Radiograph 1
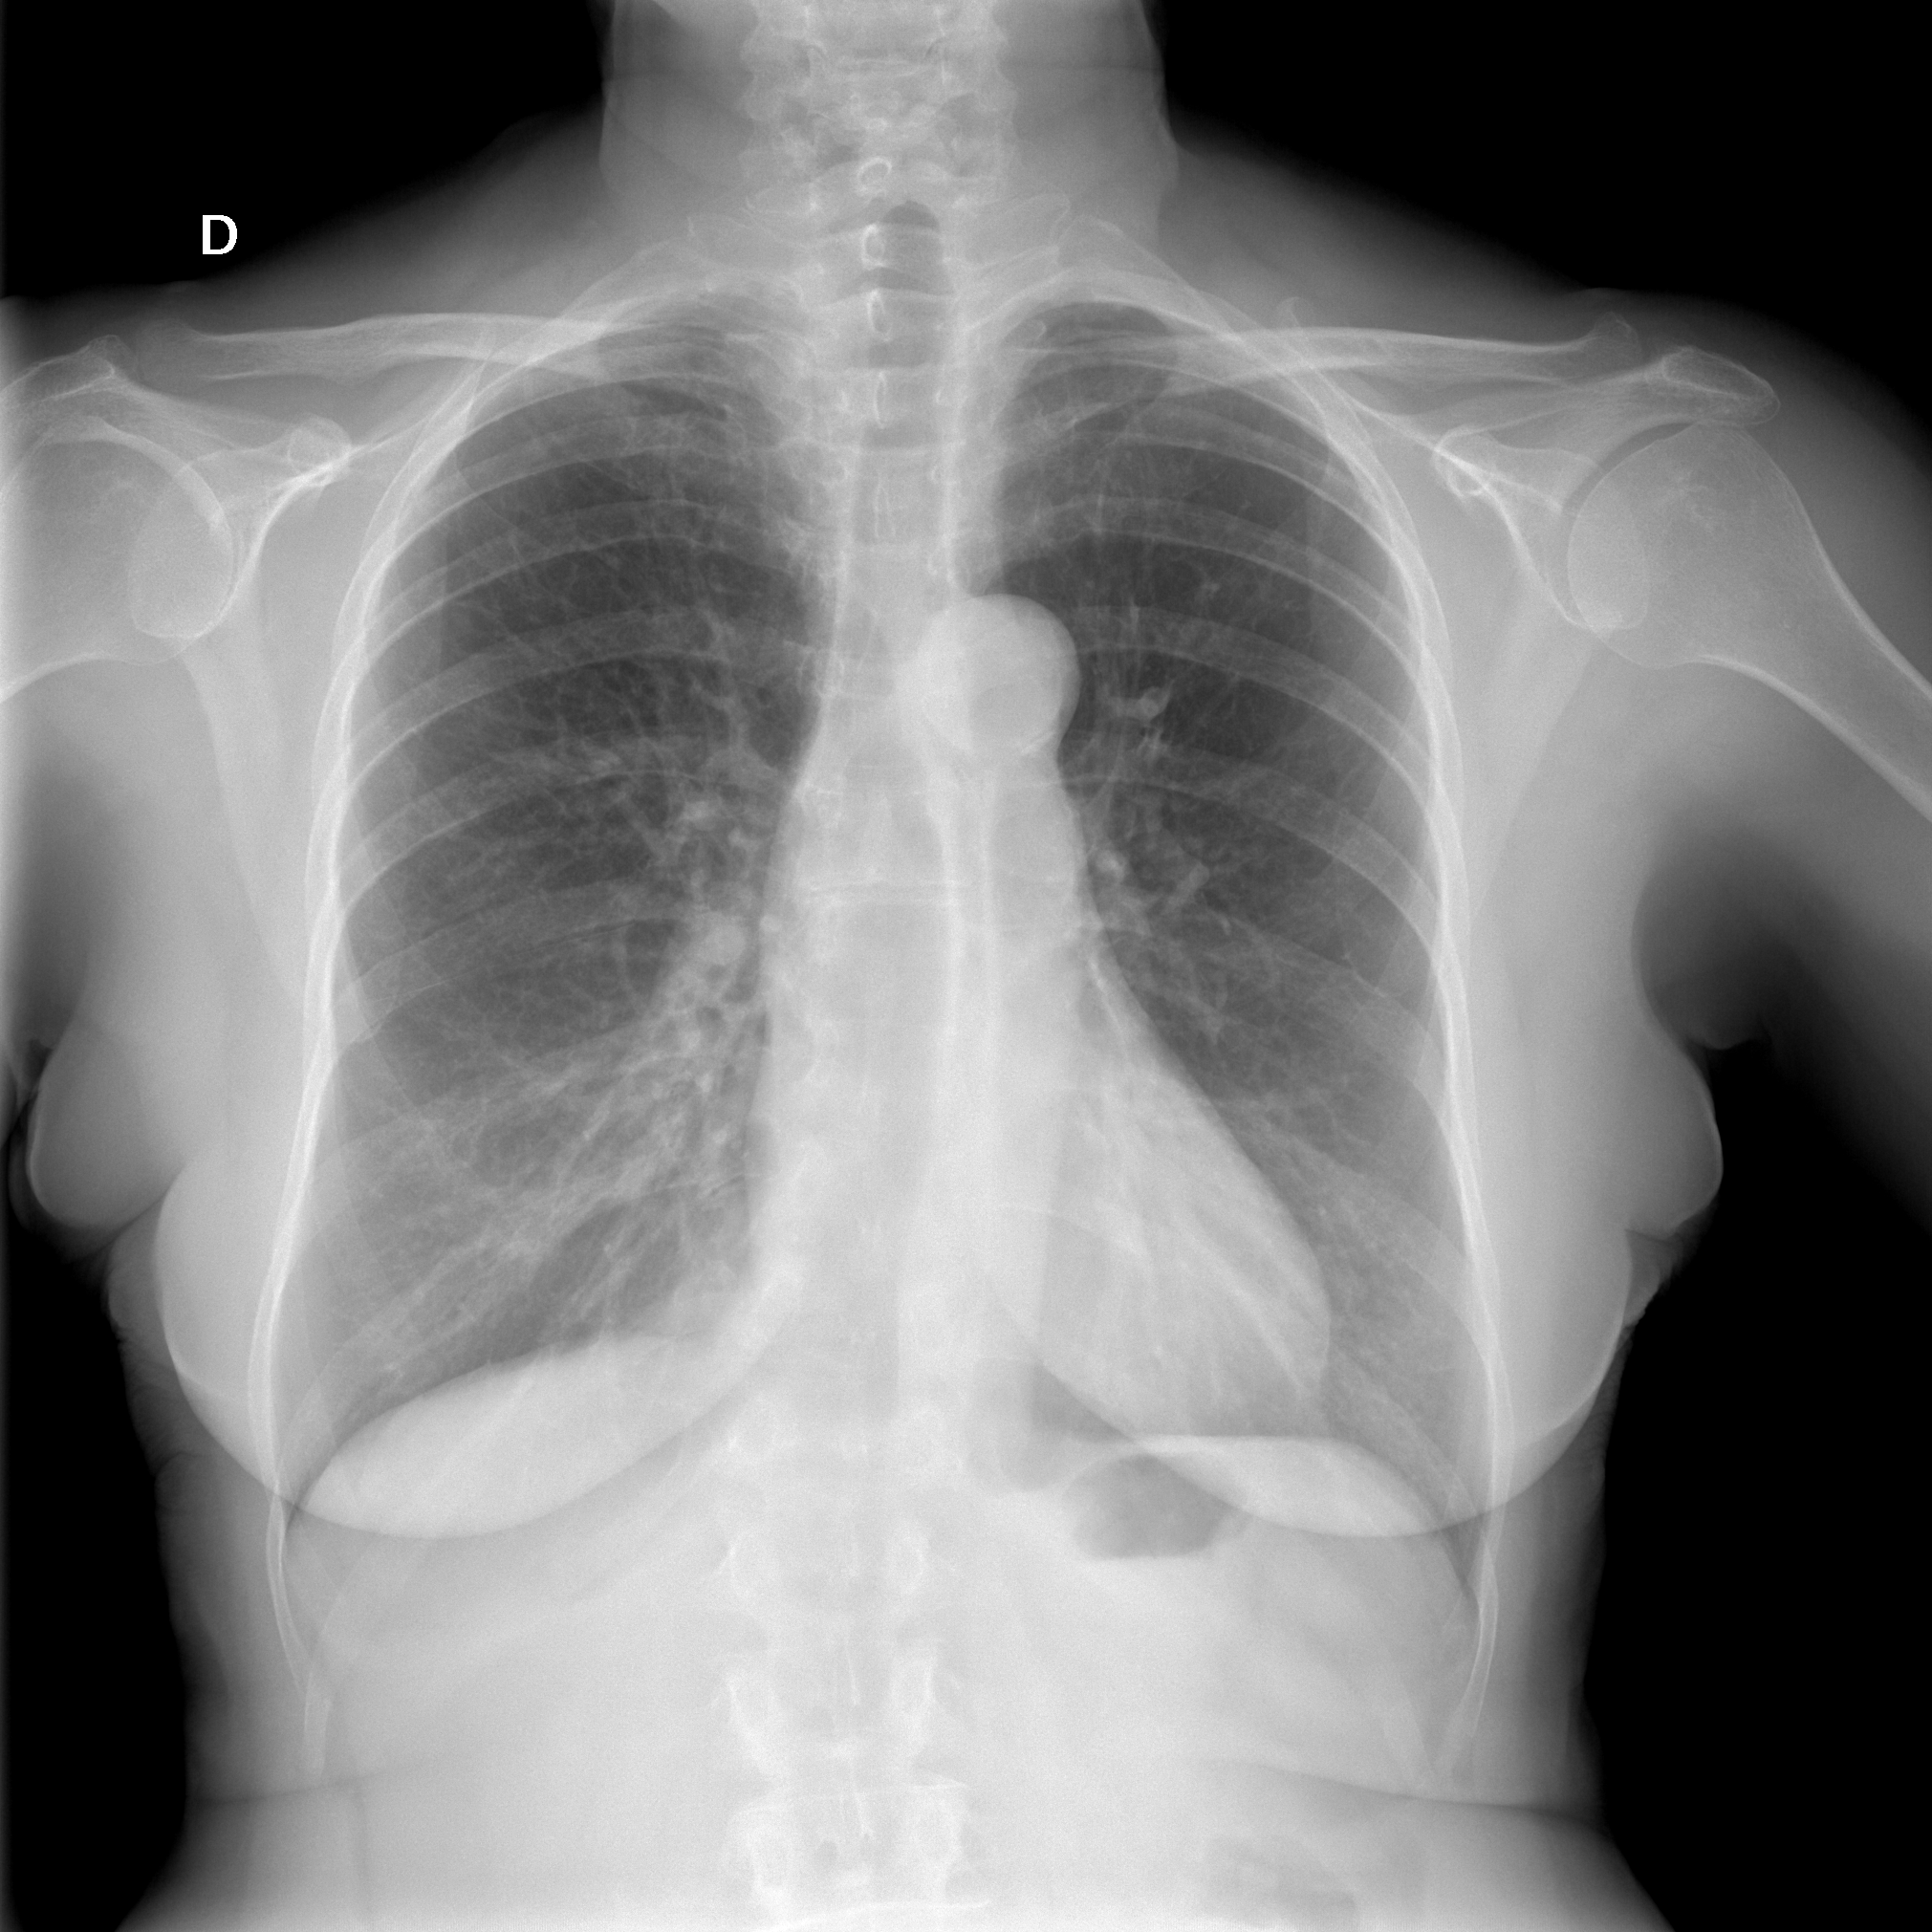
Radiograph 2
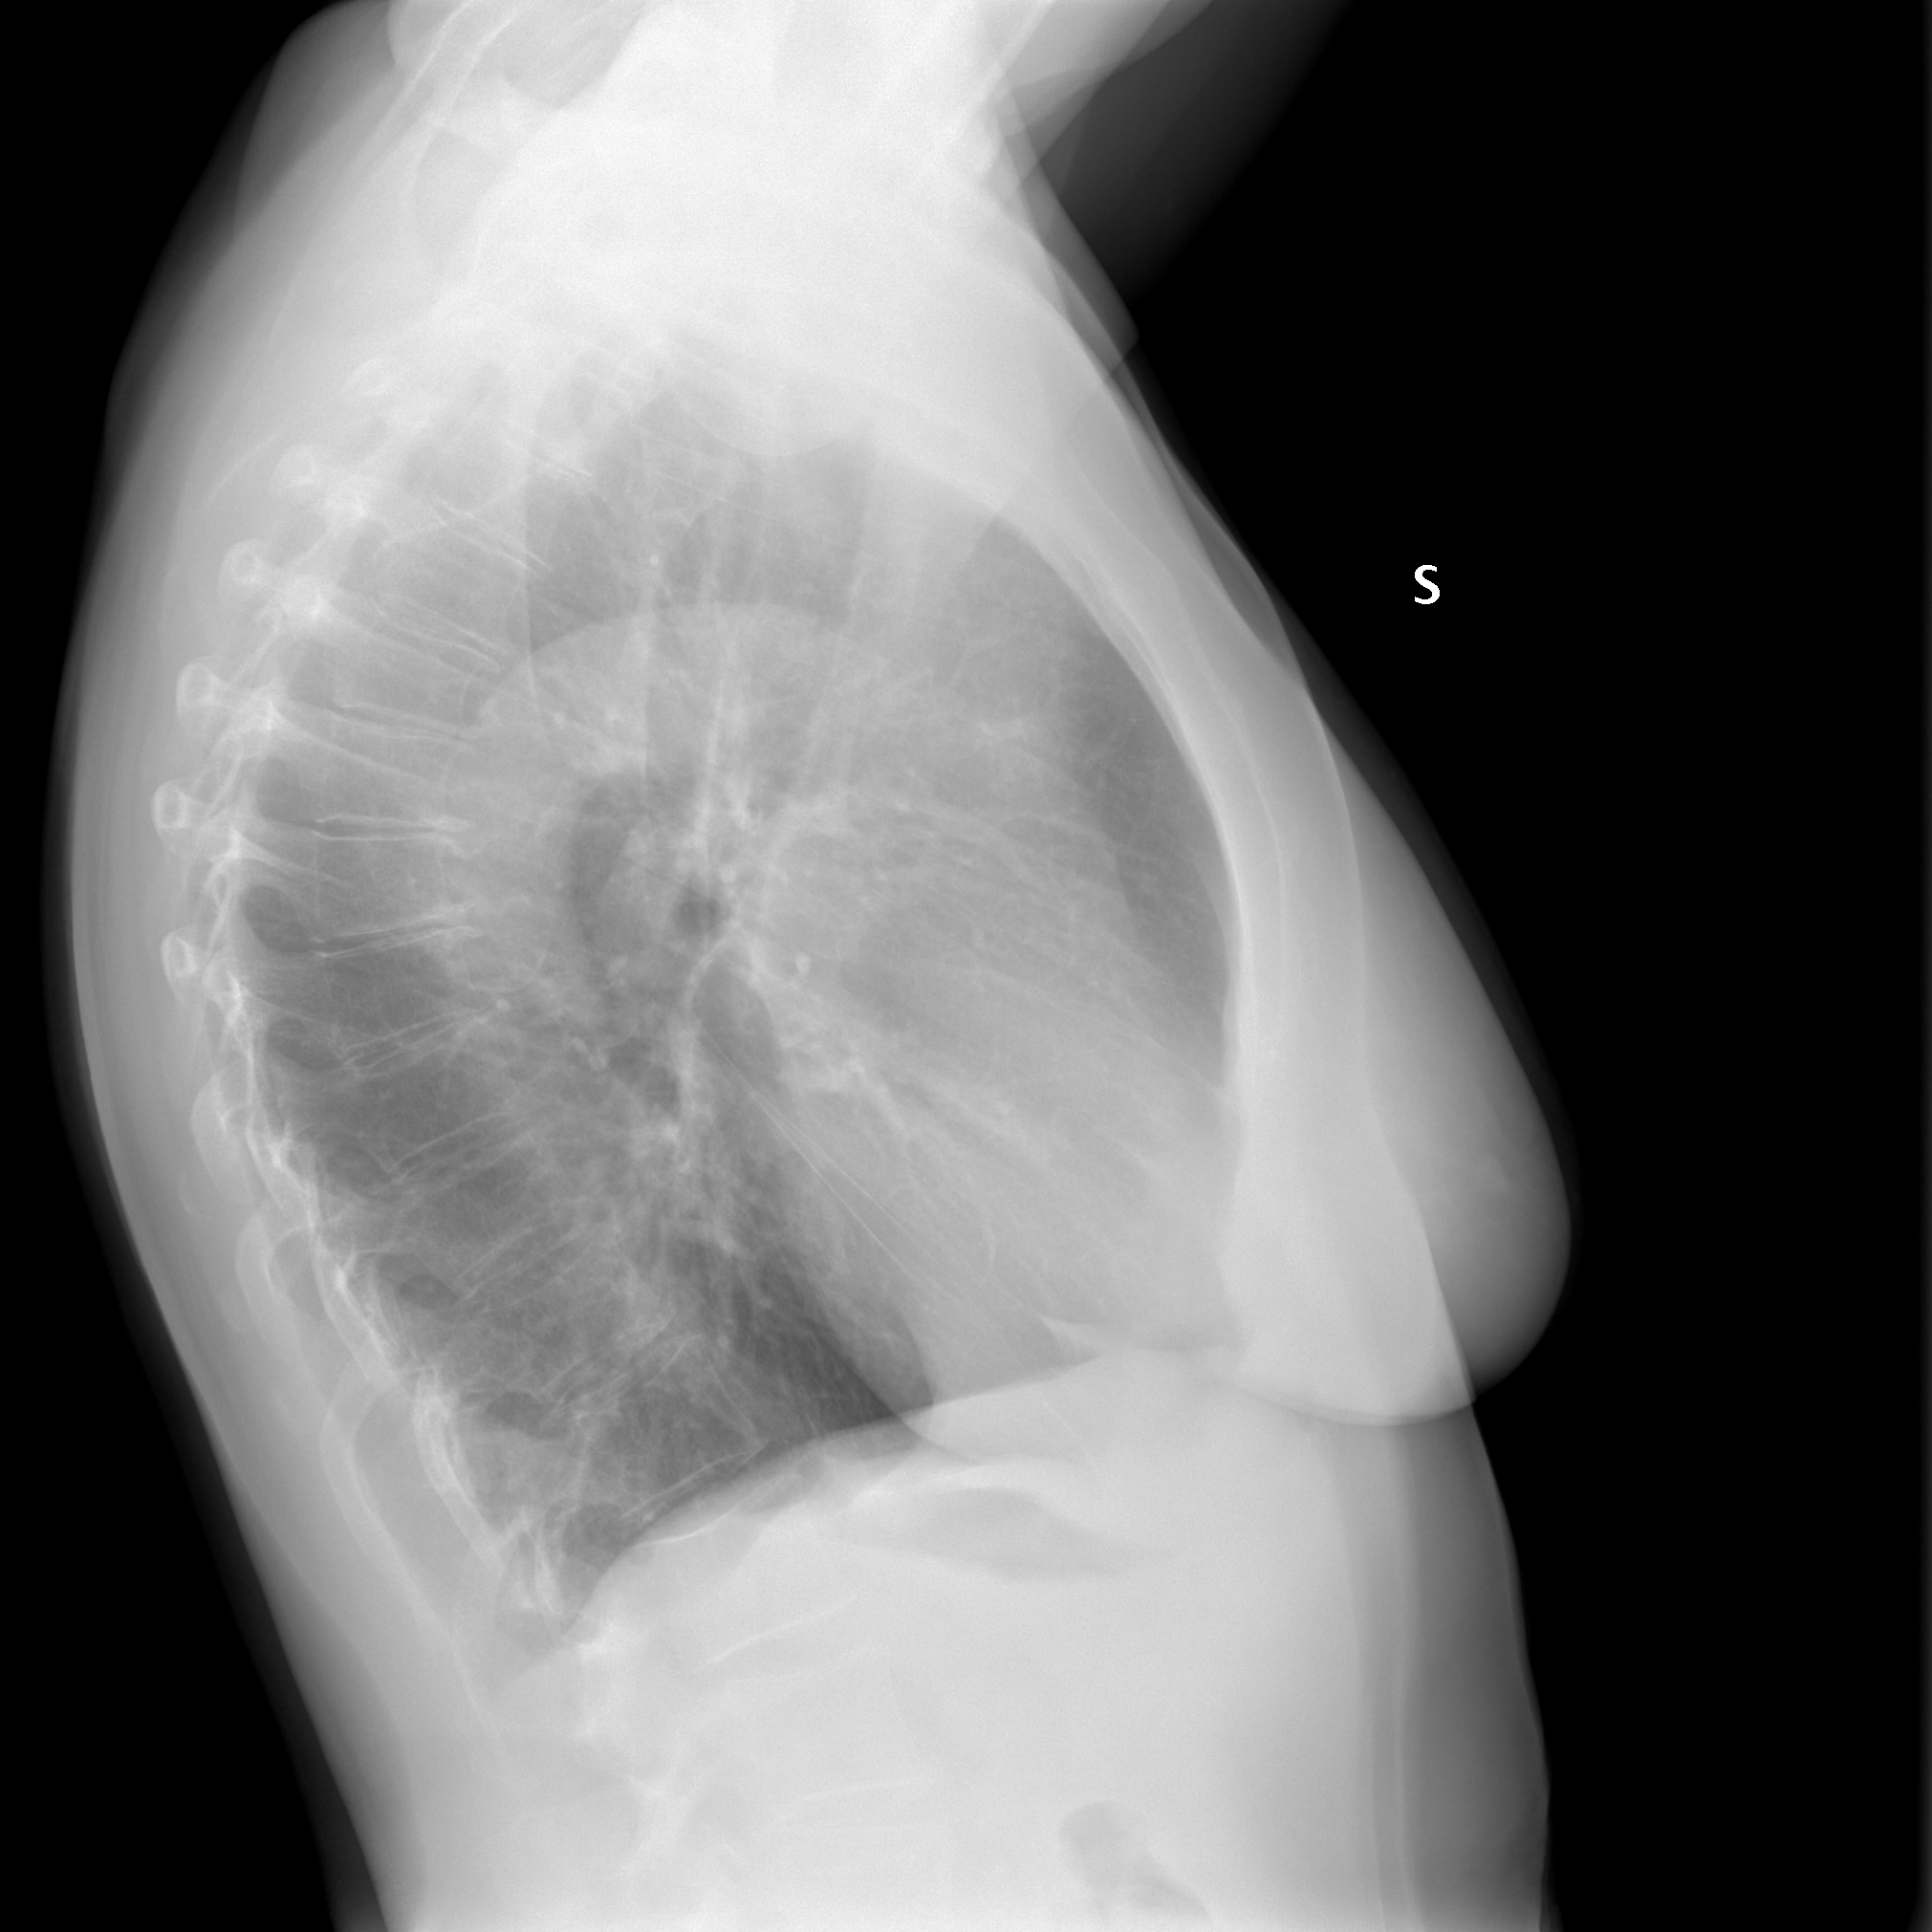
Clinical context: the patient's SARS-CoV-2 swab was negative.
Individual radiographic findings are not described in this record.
{
  "exam": "chest radiograph",
  "projection": "PA (Radiograph 1), lateral (Radiograph 2)",
  "recorded_assessment": "abnormal (finding recorded)"
}